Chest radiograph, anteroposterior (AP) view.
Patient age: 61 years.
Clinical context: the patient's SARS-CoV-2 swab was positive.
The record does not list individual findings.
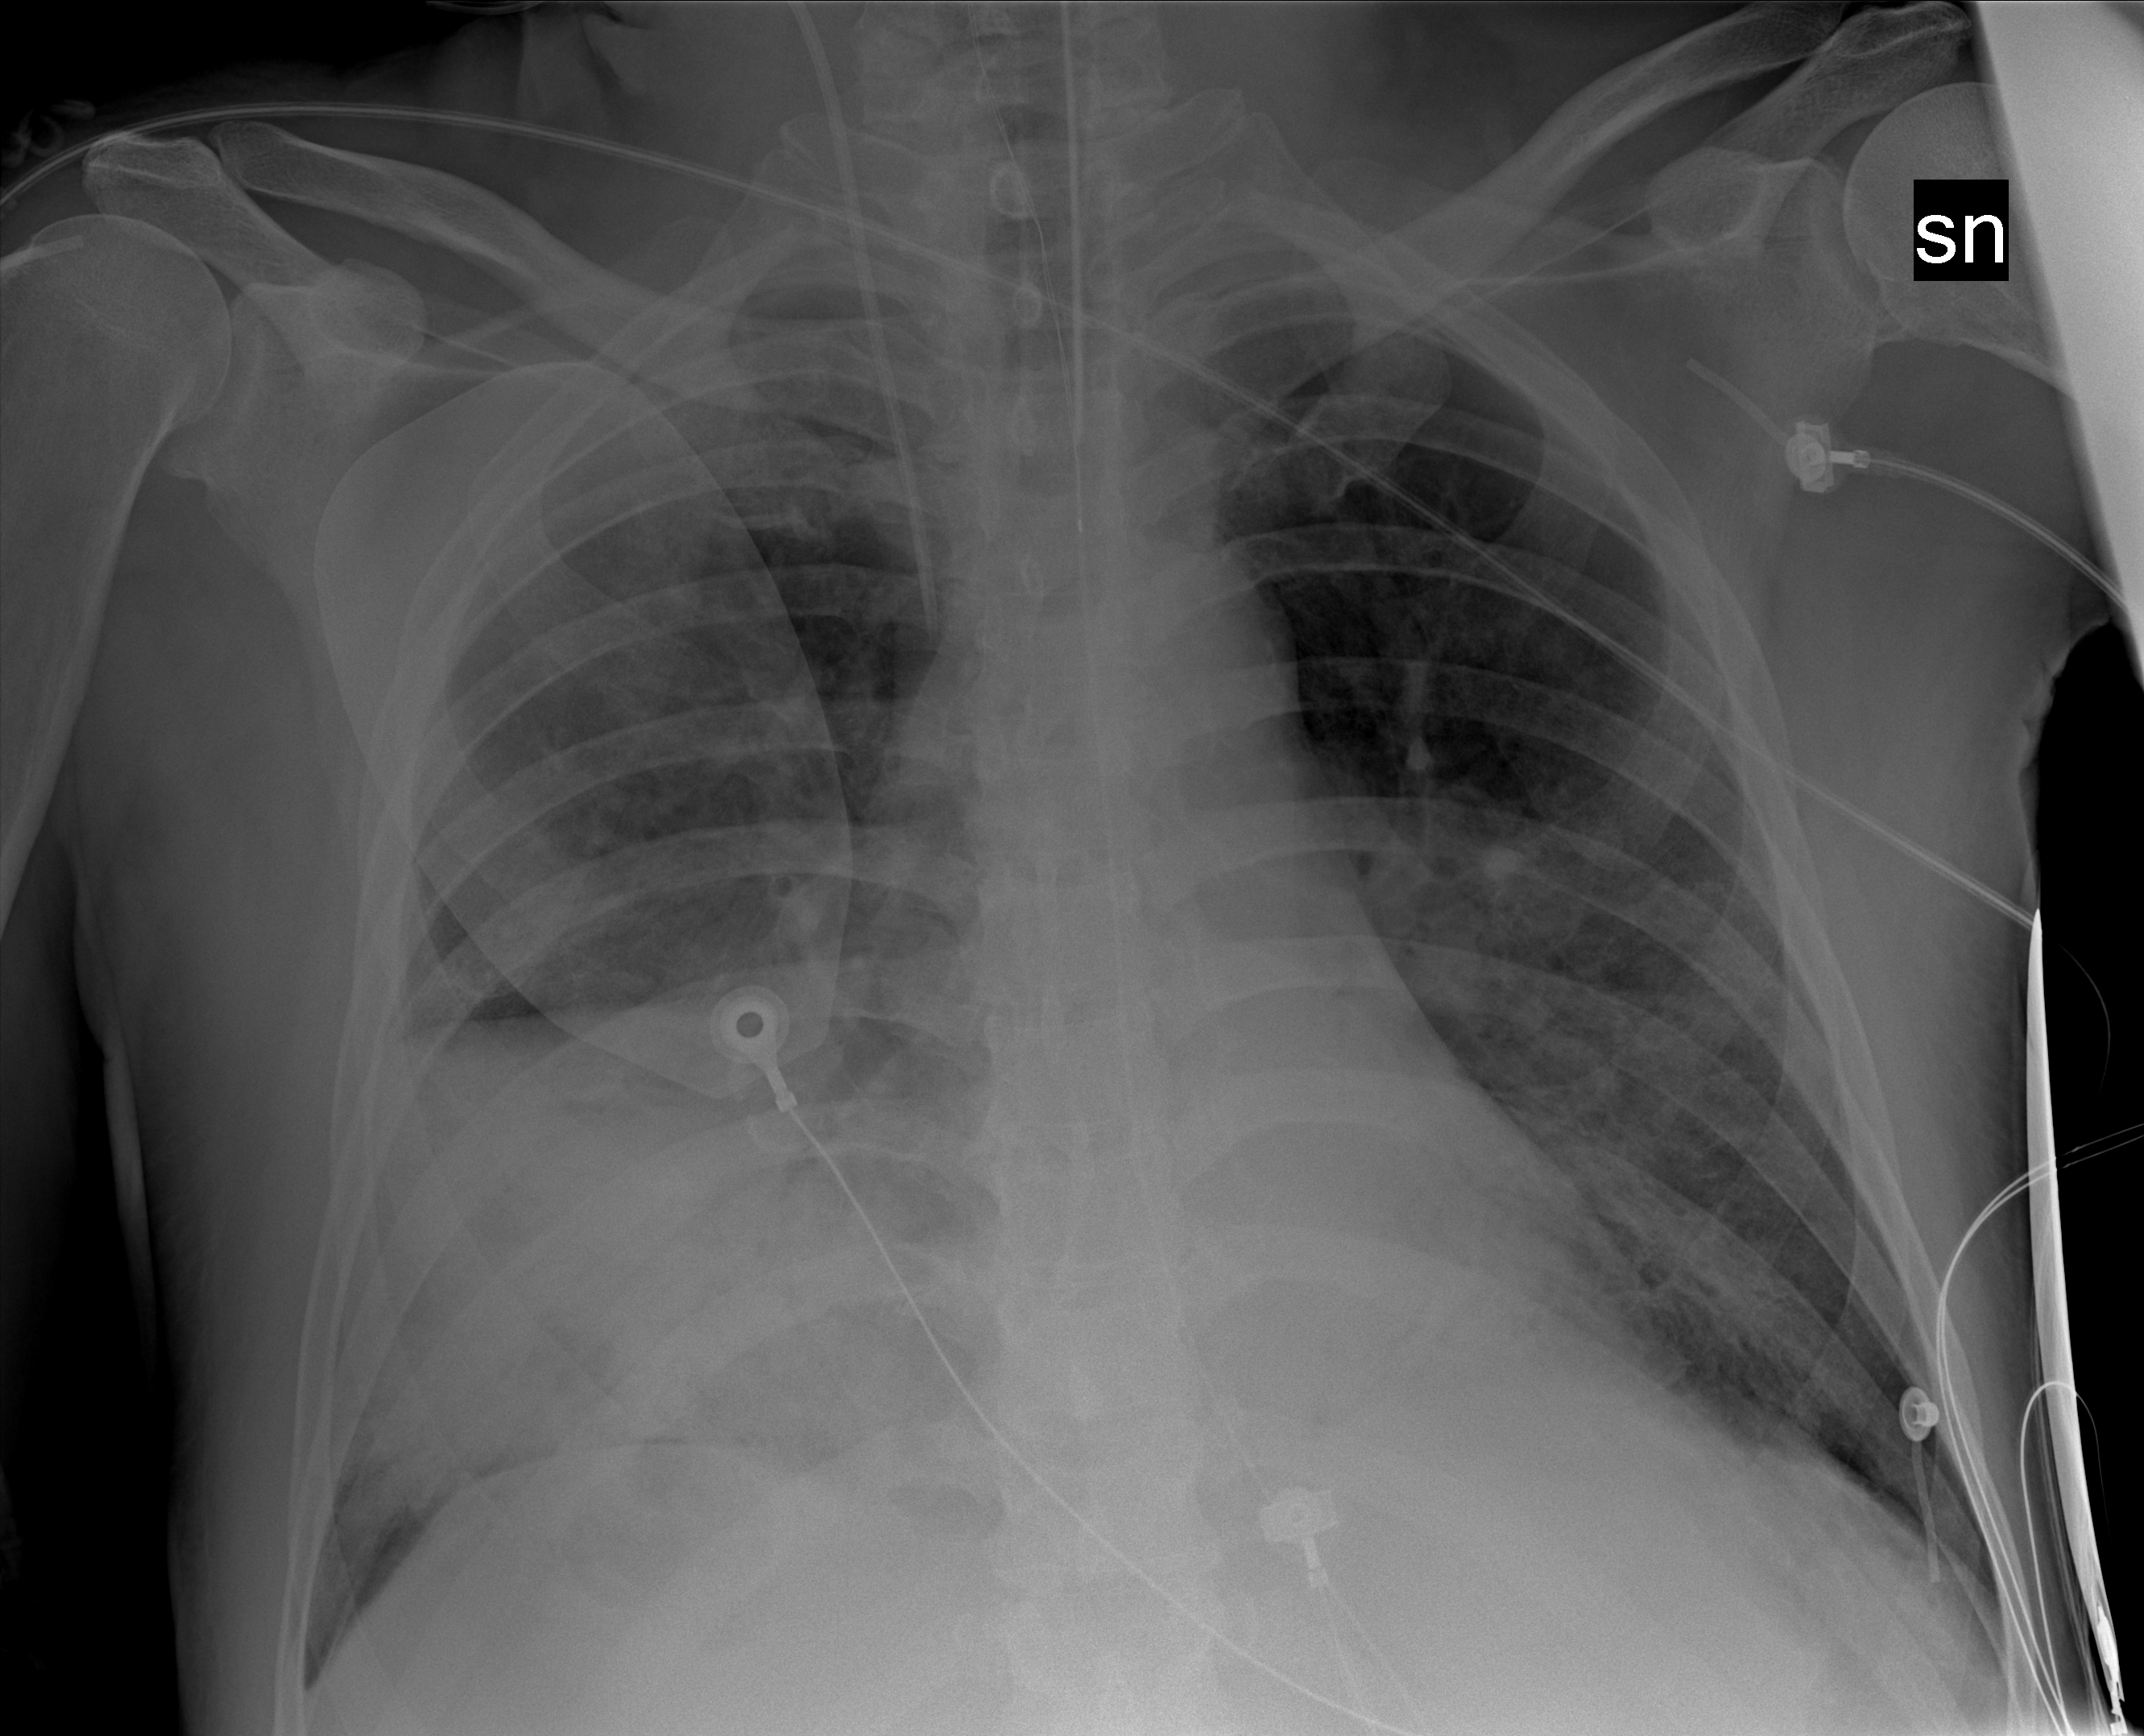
Patient sex: male
Radiologists' label: abnormal (finding recorded)